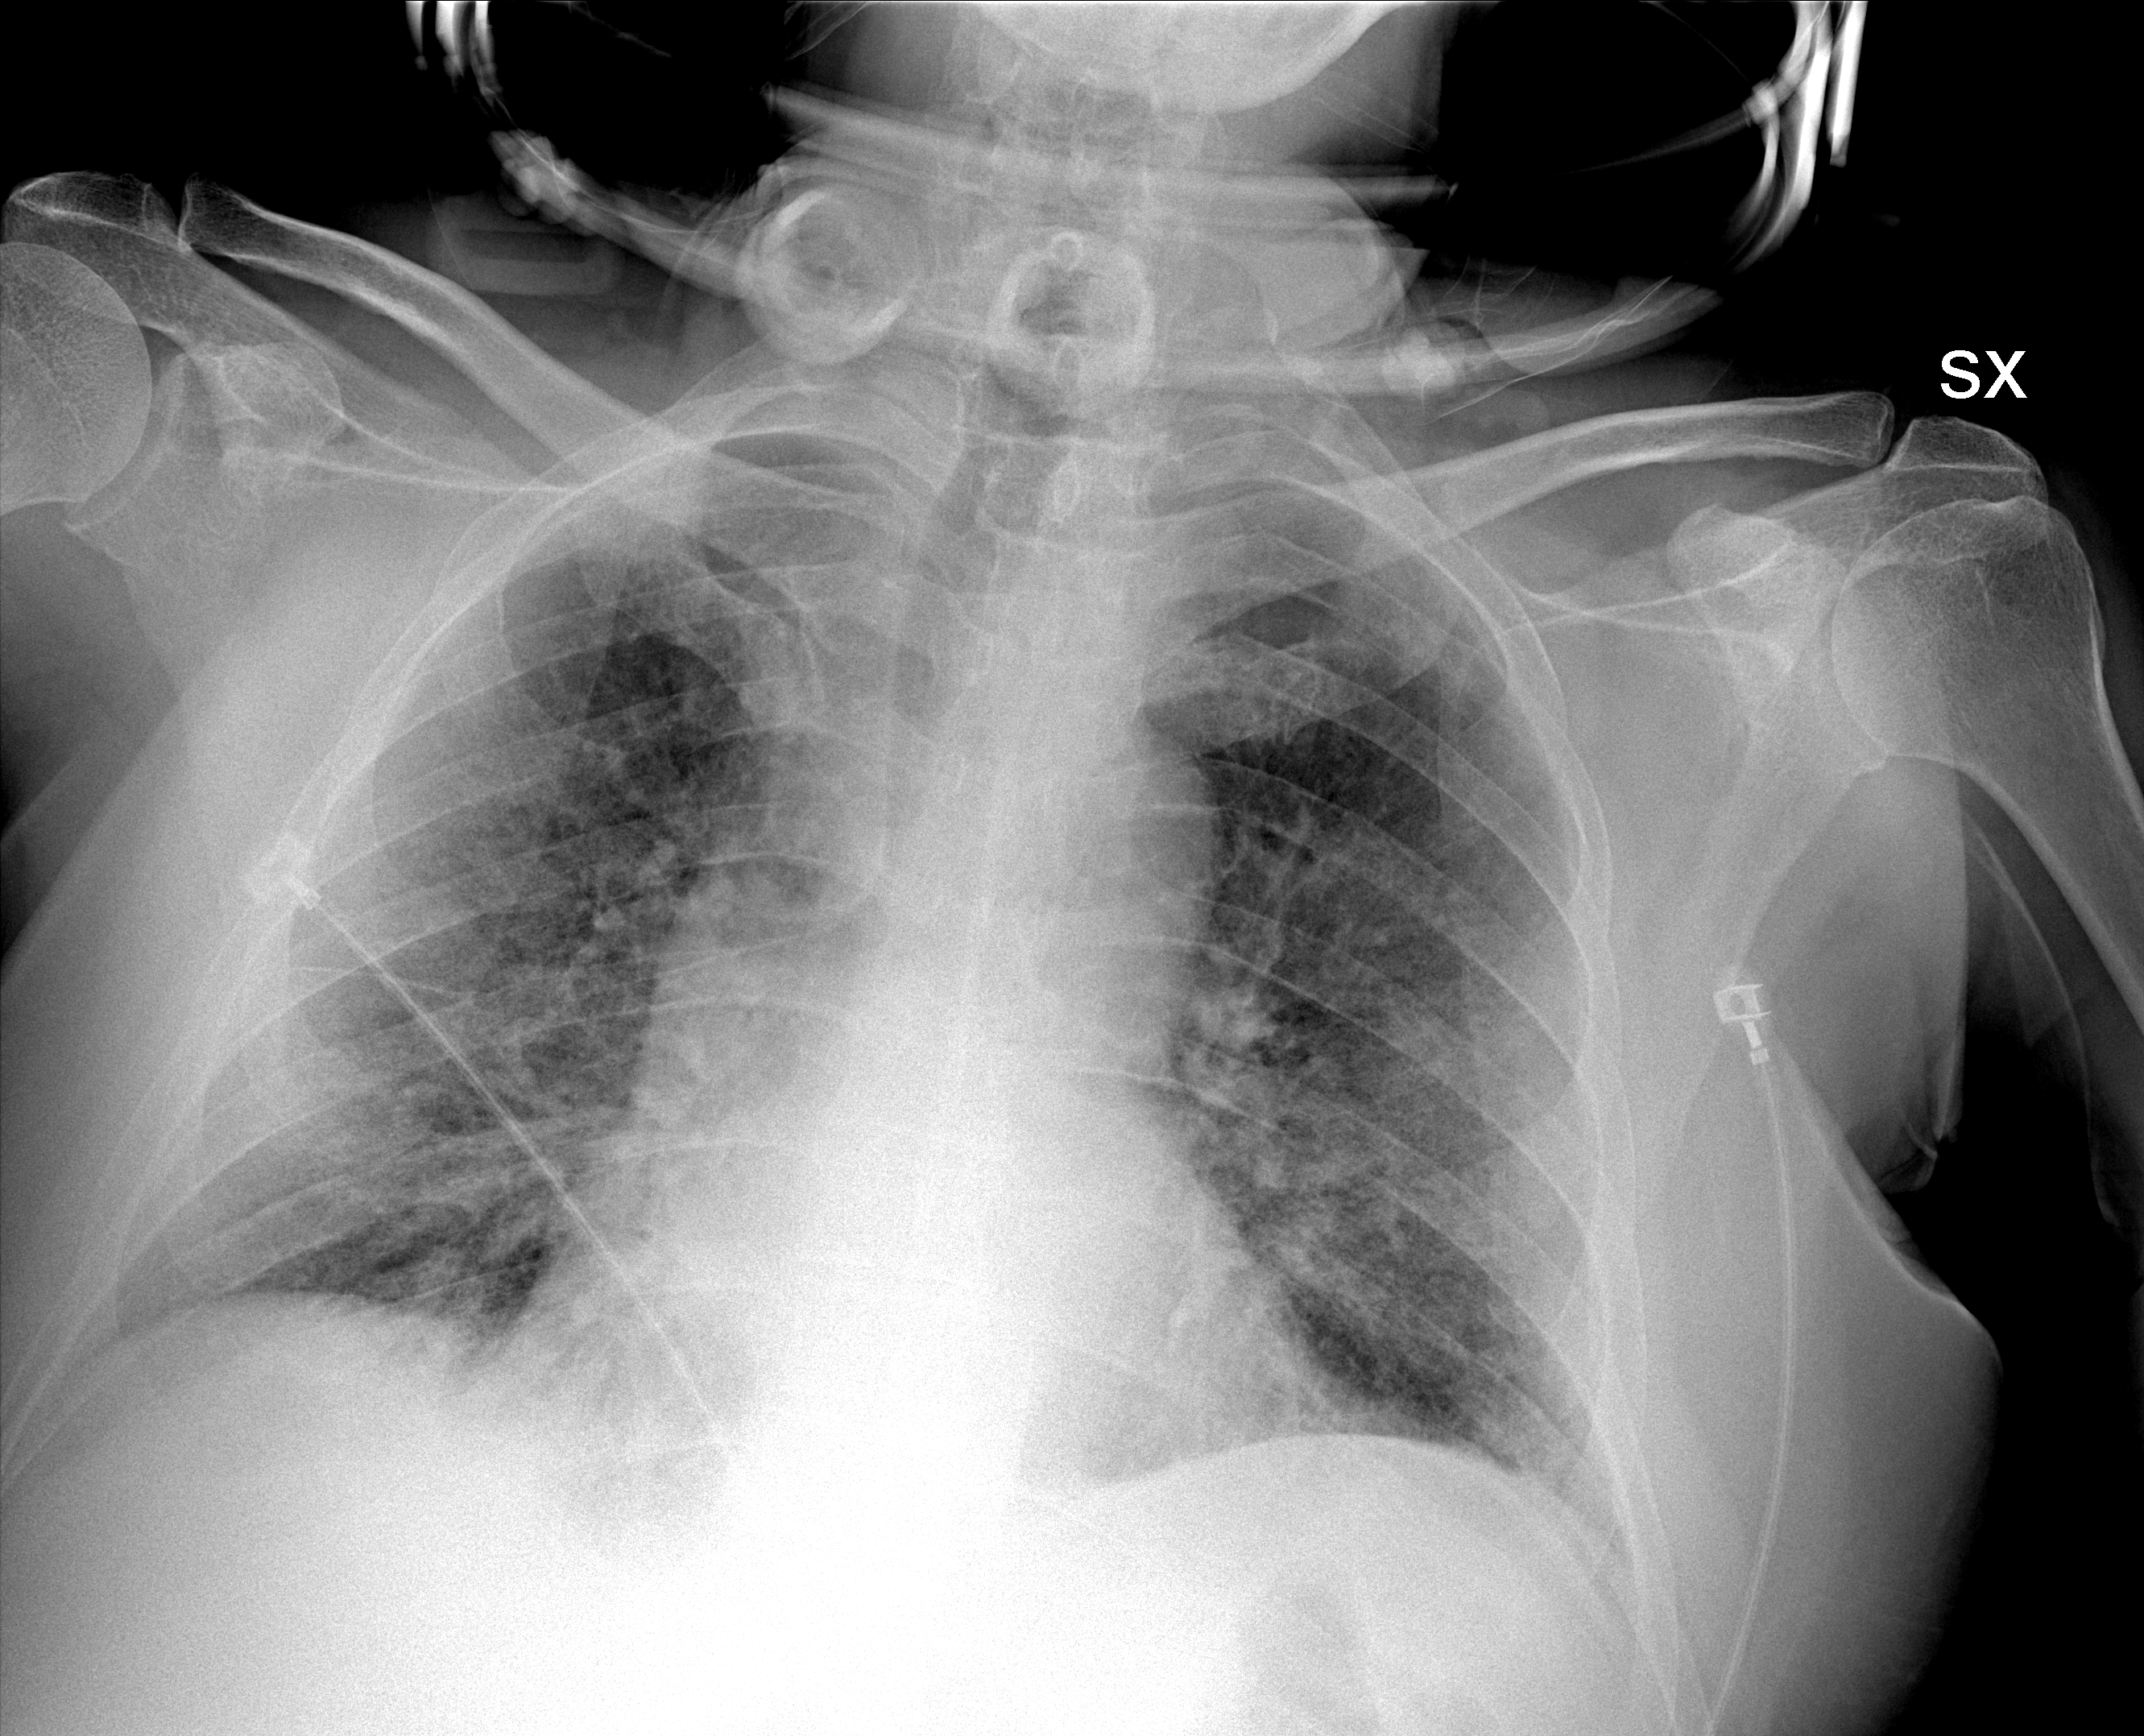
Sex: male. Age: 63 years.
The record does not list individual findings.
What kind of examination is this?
Chest radiograph, AP (anteroposterior) view.
The nasopharyngeal swab was positive for SARS-CoV-2.
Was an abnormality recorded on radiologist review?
Yes. Radiologists recorded an abnormal finding.